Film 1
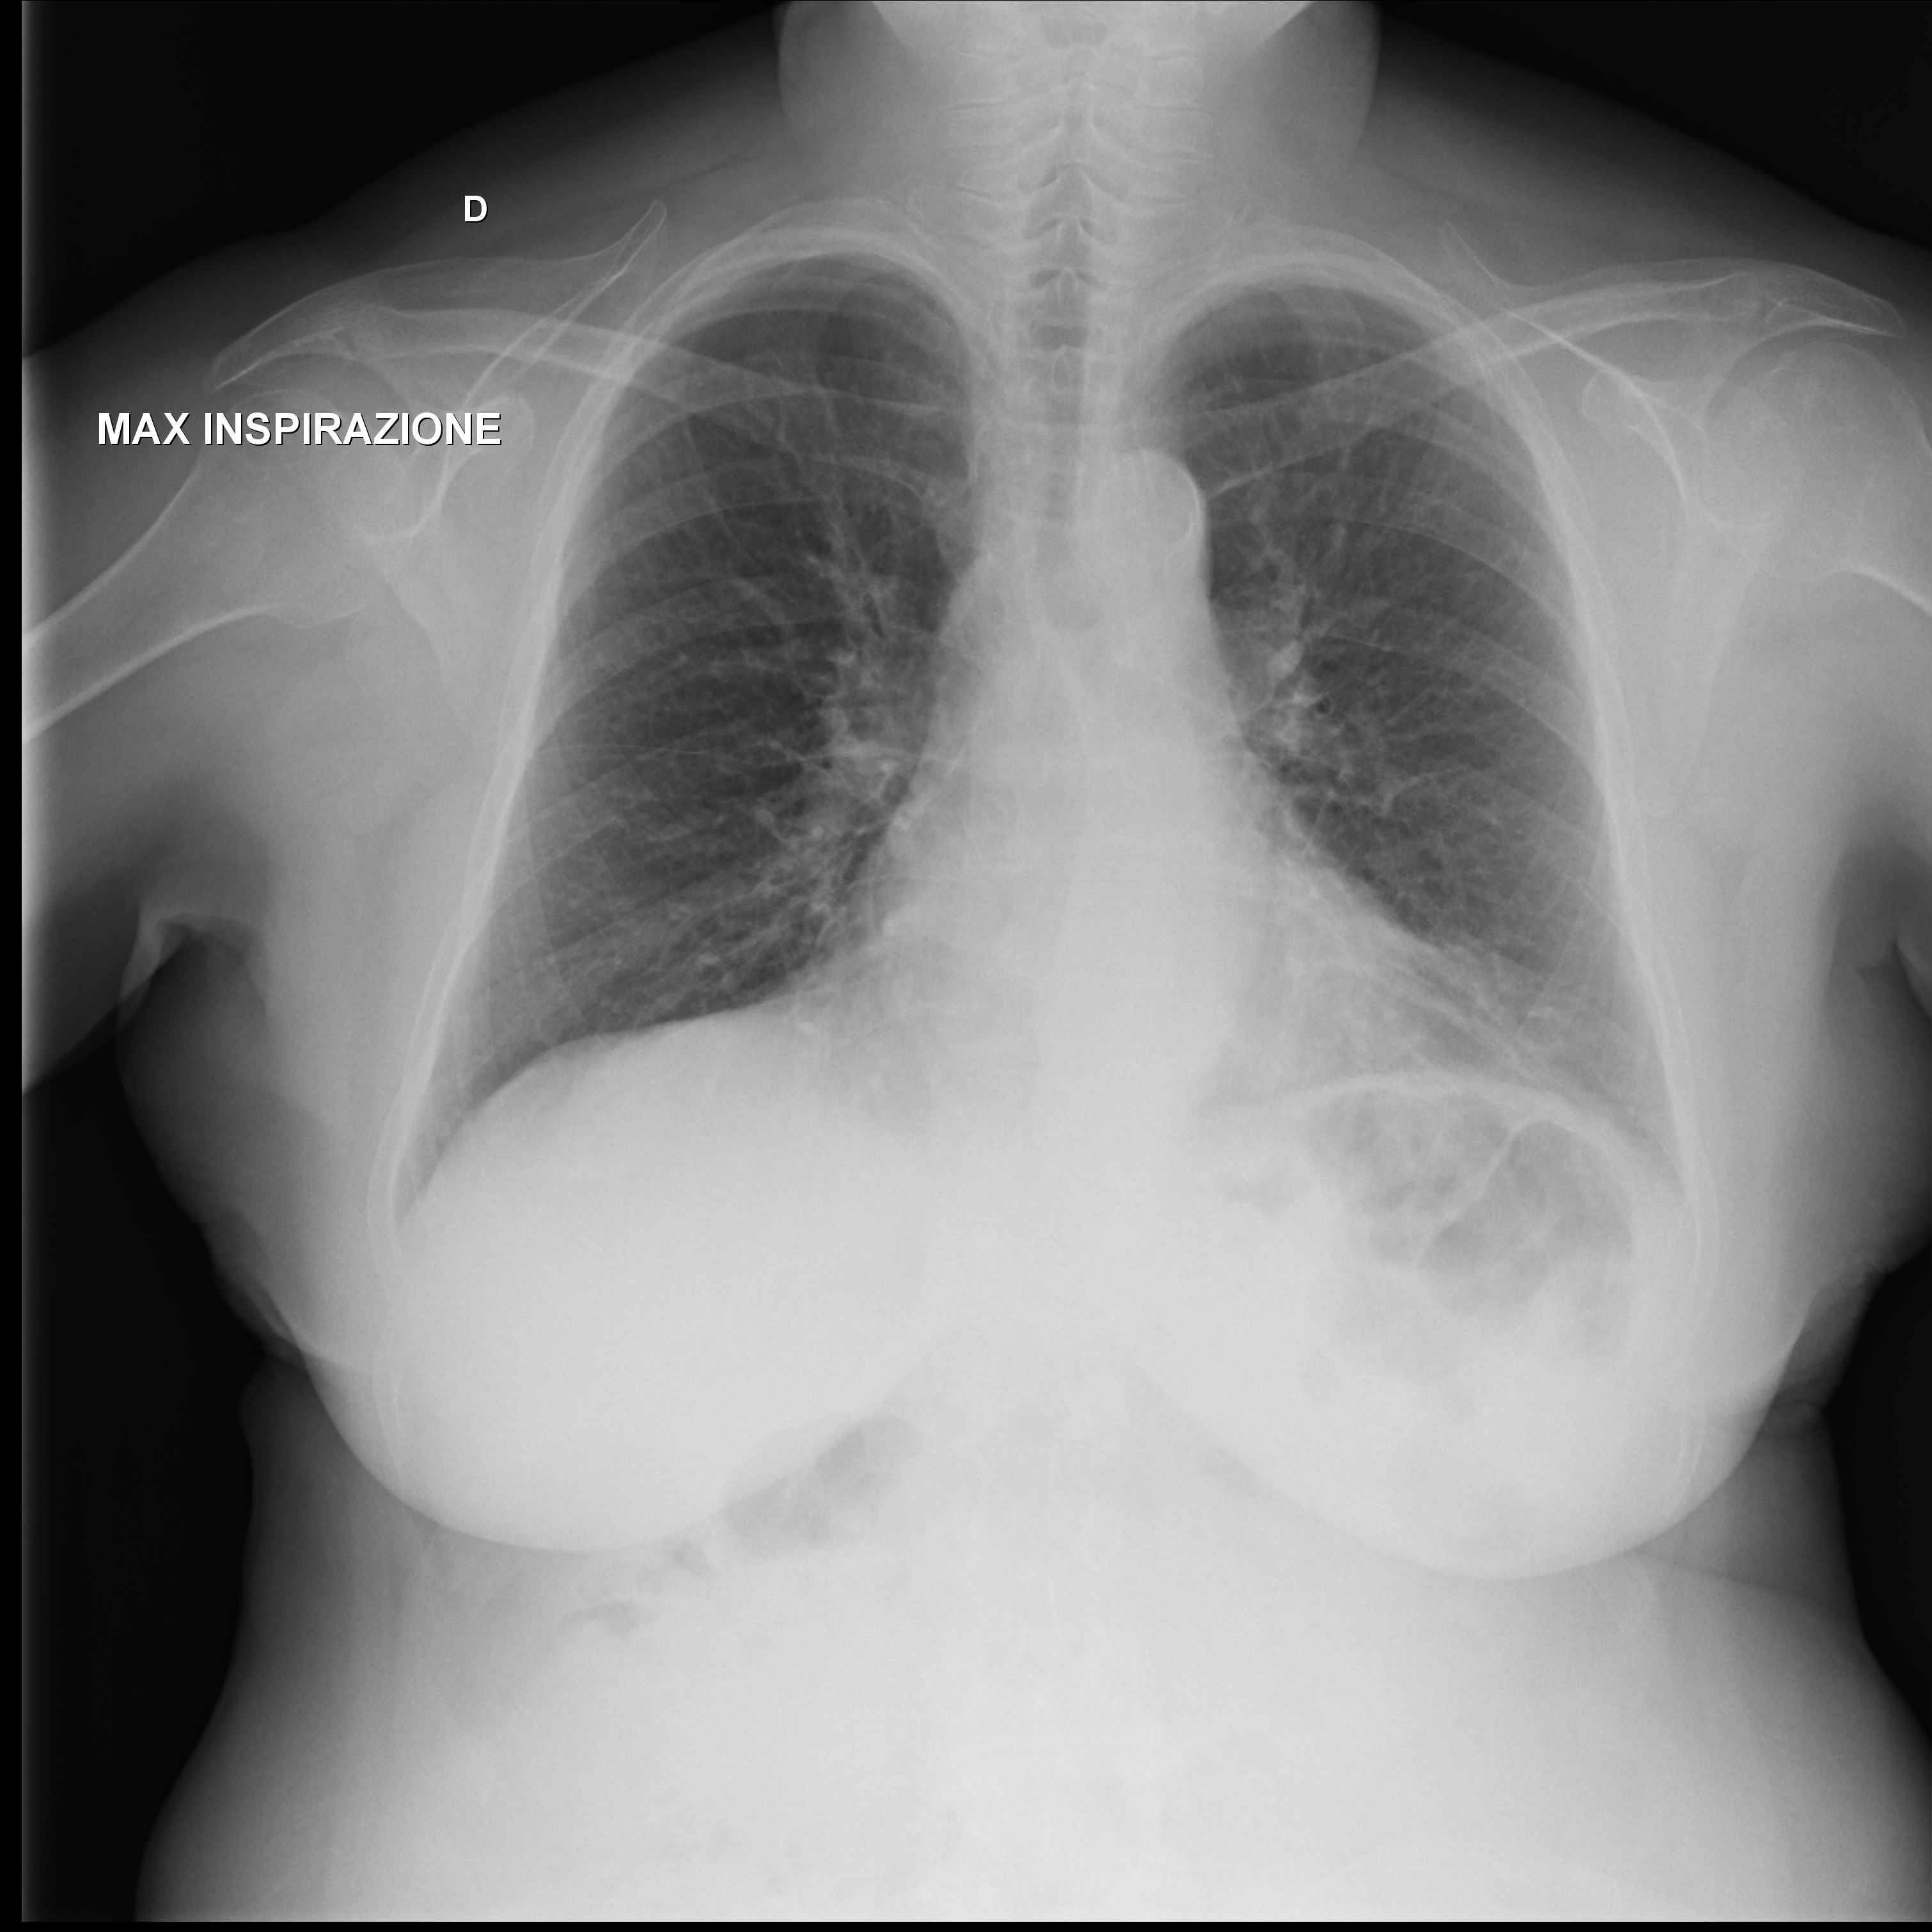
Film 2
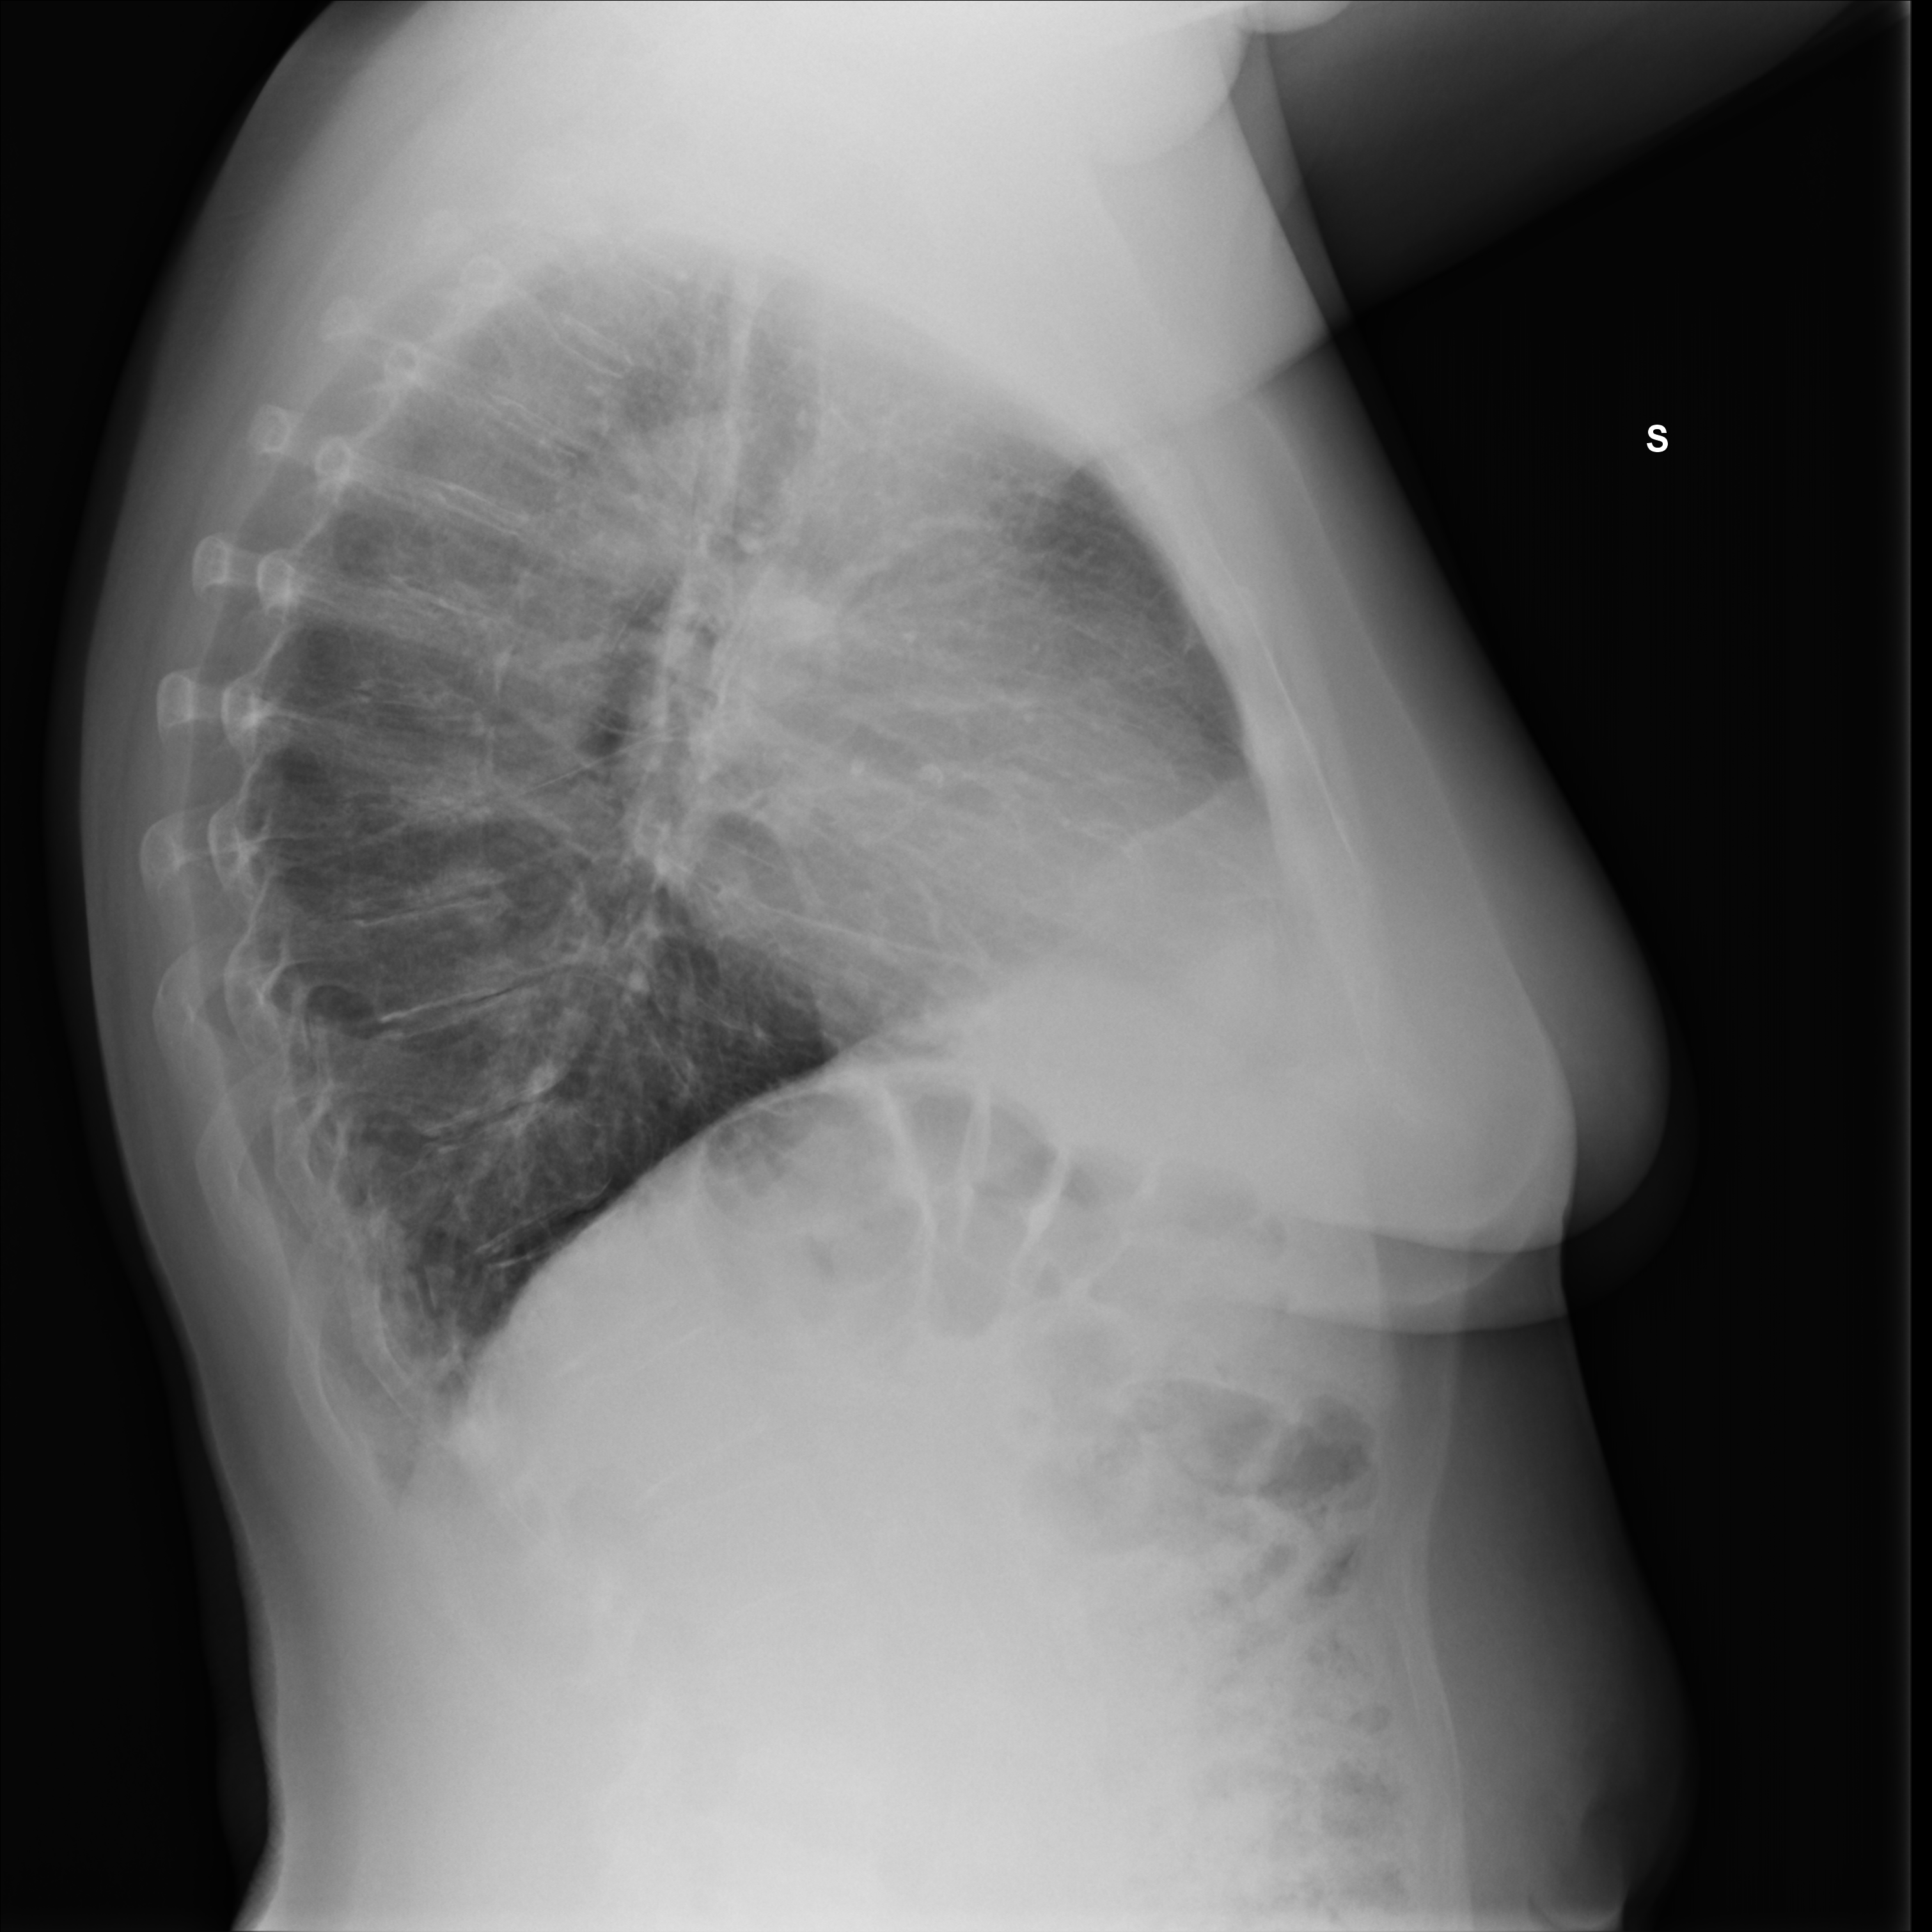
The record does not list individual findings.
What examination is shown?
Chest X-ray, two images: PA (Film 1), lateral (Film 2).
The nasopharyngeal swab was negative for SARS-CoV-2.
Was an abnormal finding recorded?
No. The examination was classed as showing no apparent lung pathology.